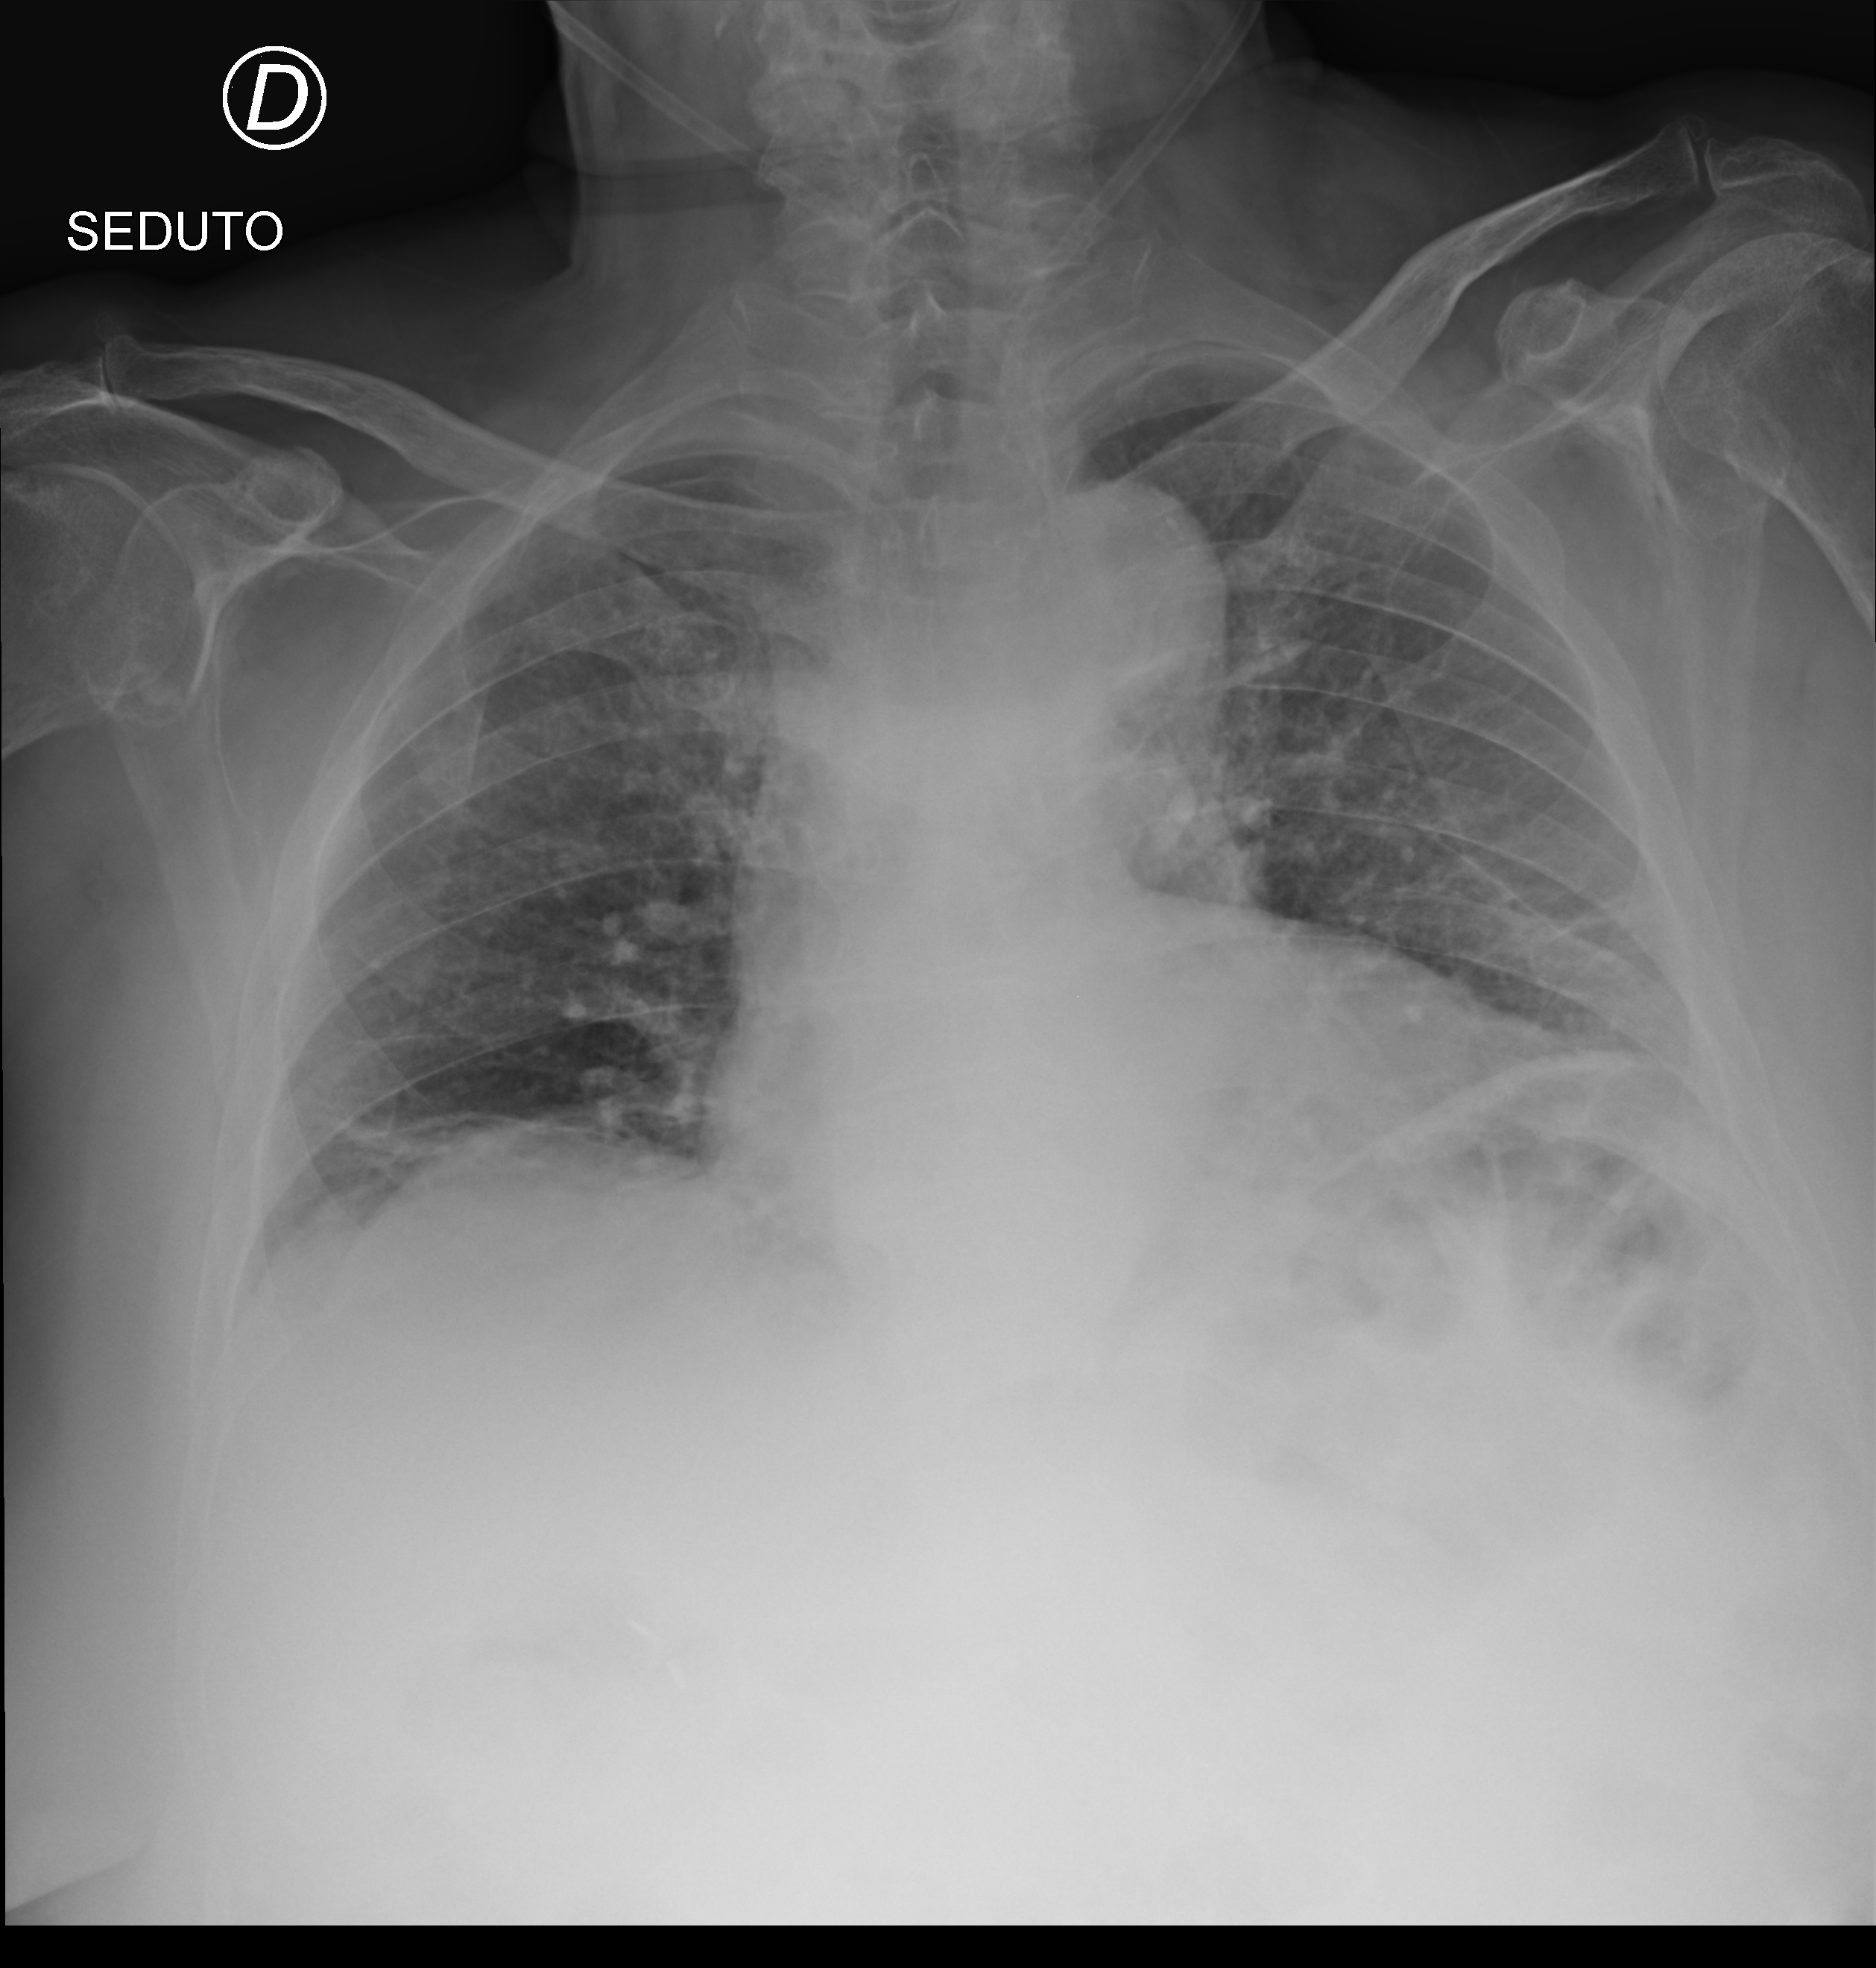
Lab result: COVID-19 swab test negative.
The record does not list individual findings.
Examination: chest X-ray
Projection: anteroposterior (AP)
Recorded assessment: abnormal (finding recorded)